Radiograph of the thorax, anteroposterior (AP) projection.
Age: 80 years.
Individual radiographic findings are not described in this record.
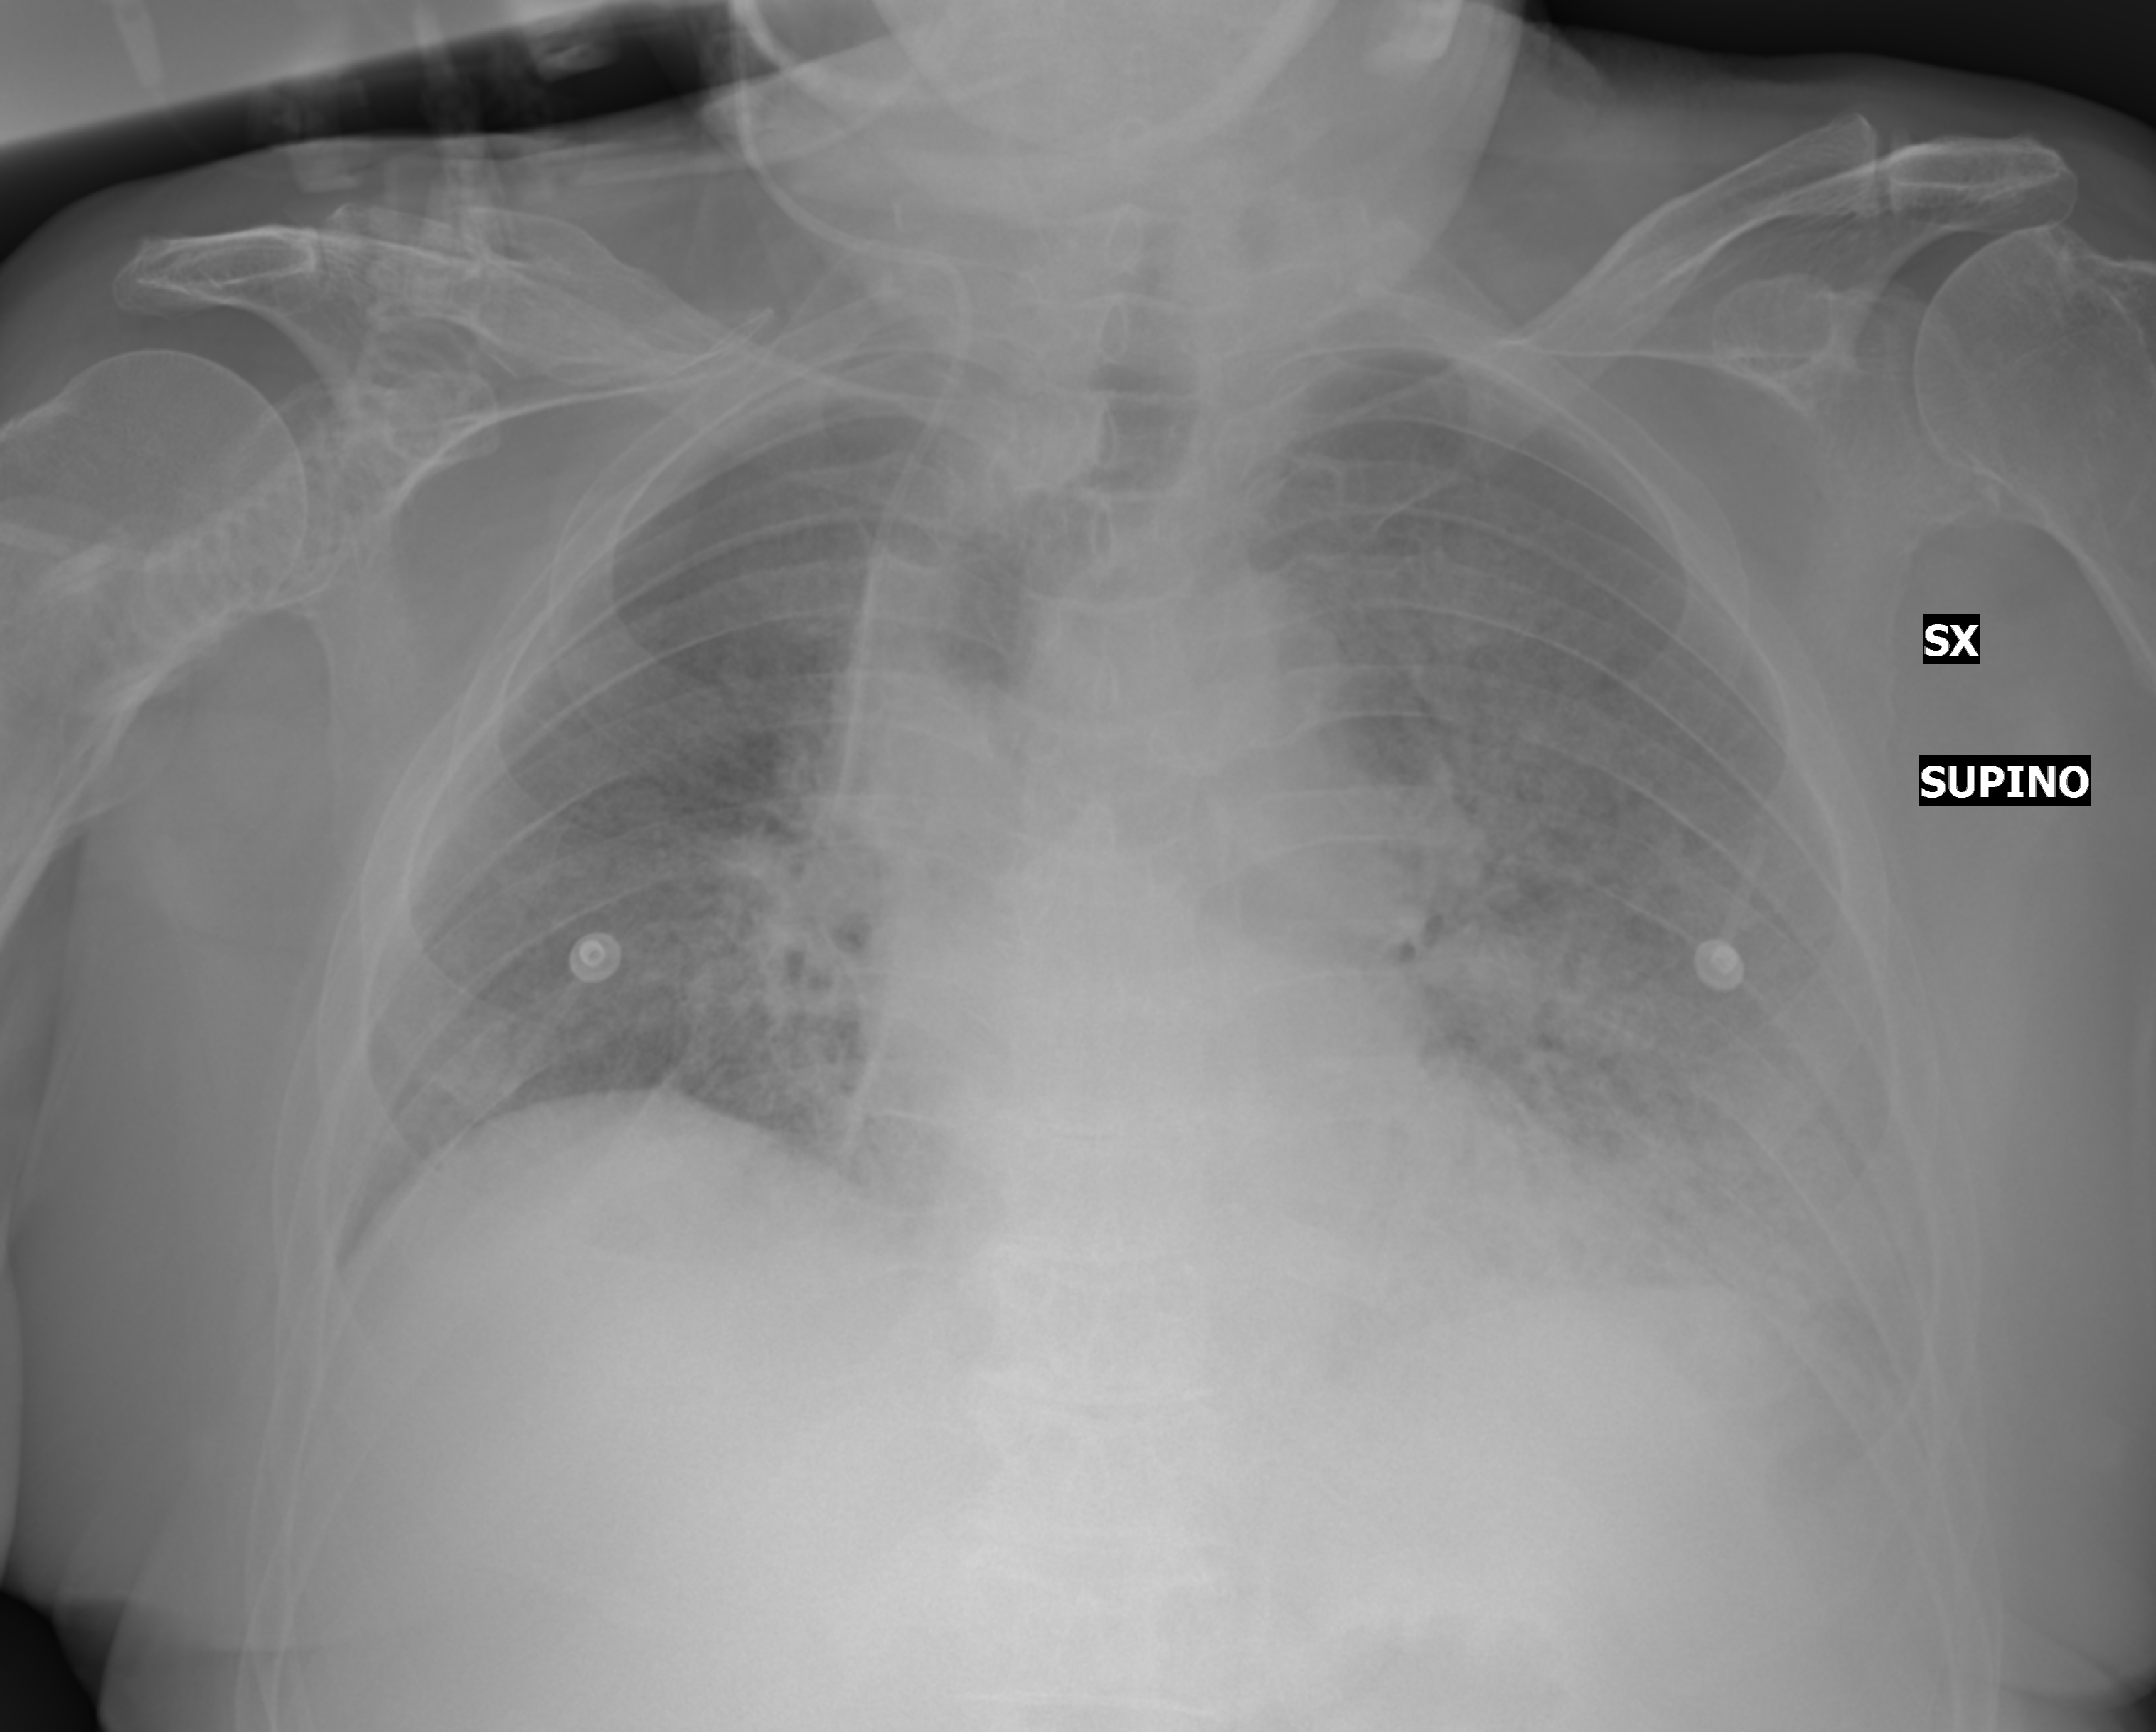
Patient sex: male
SARS-CoV-2 swab result: positive (virus detected)